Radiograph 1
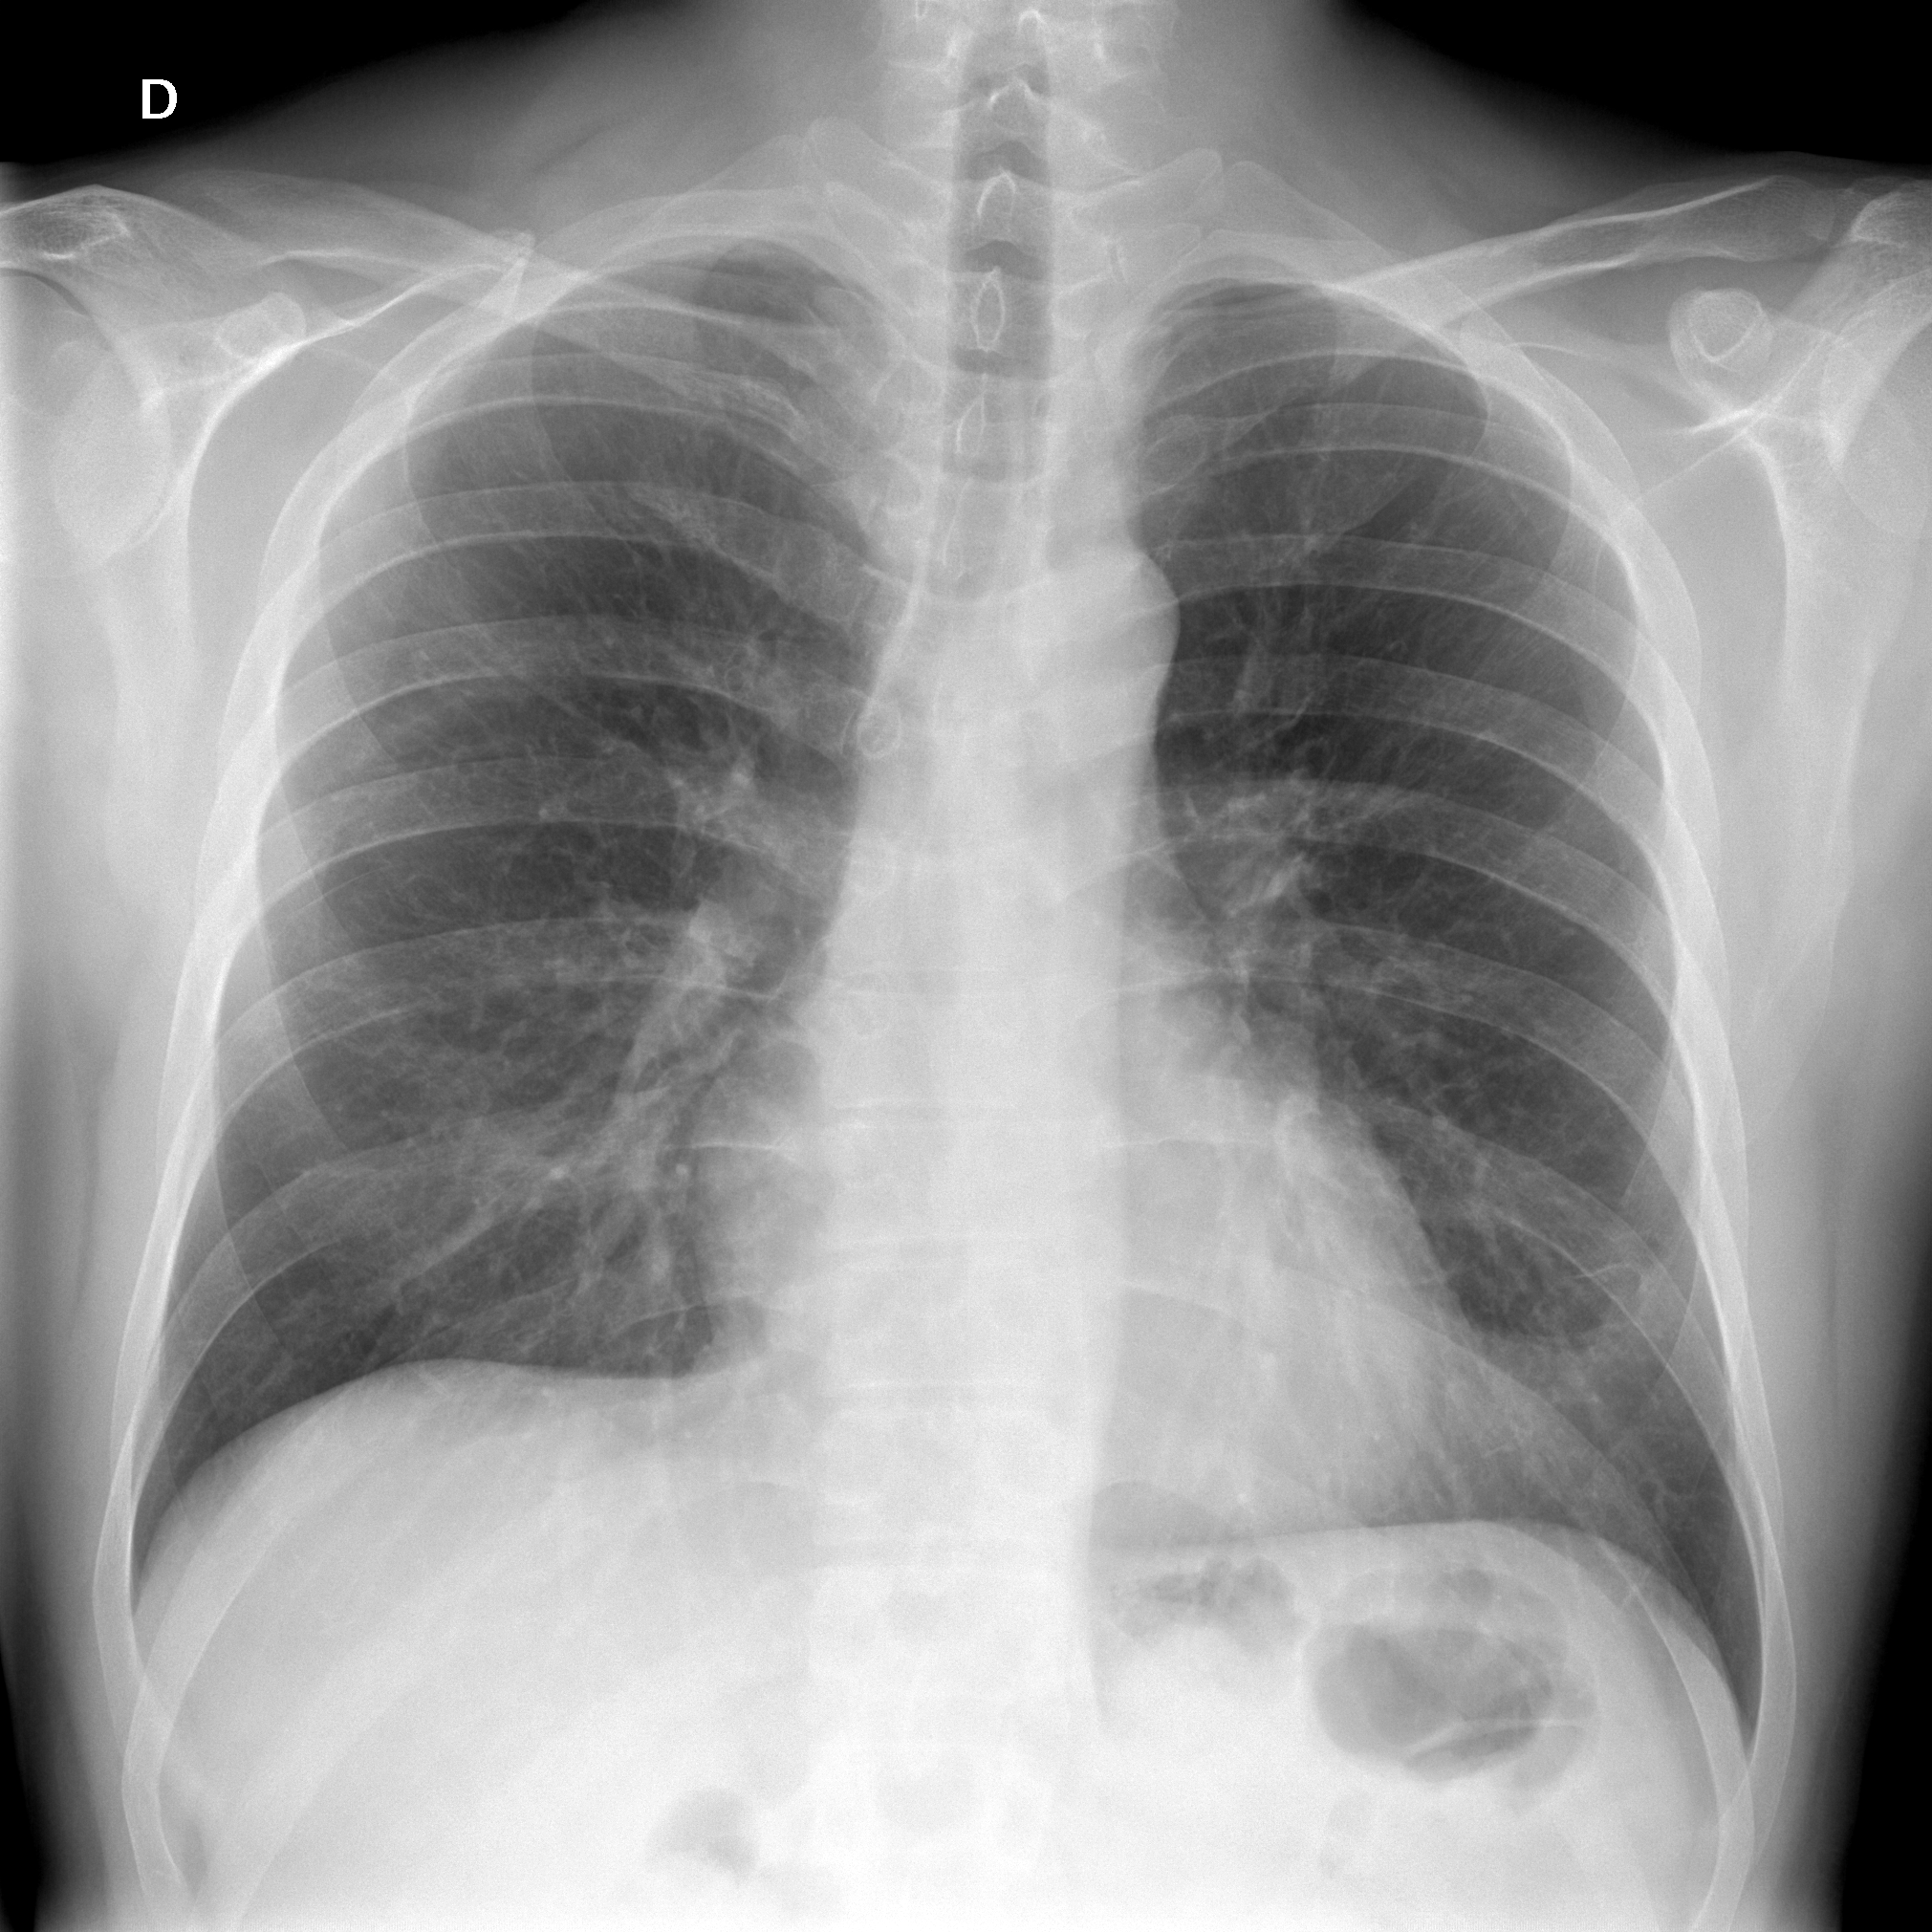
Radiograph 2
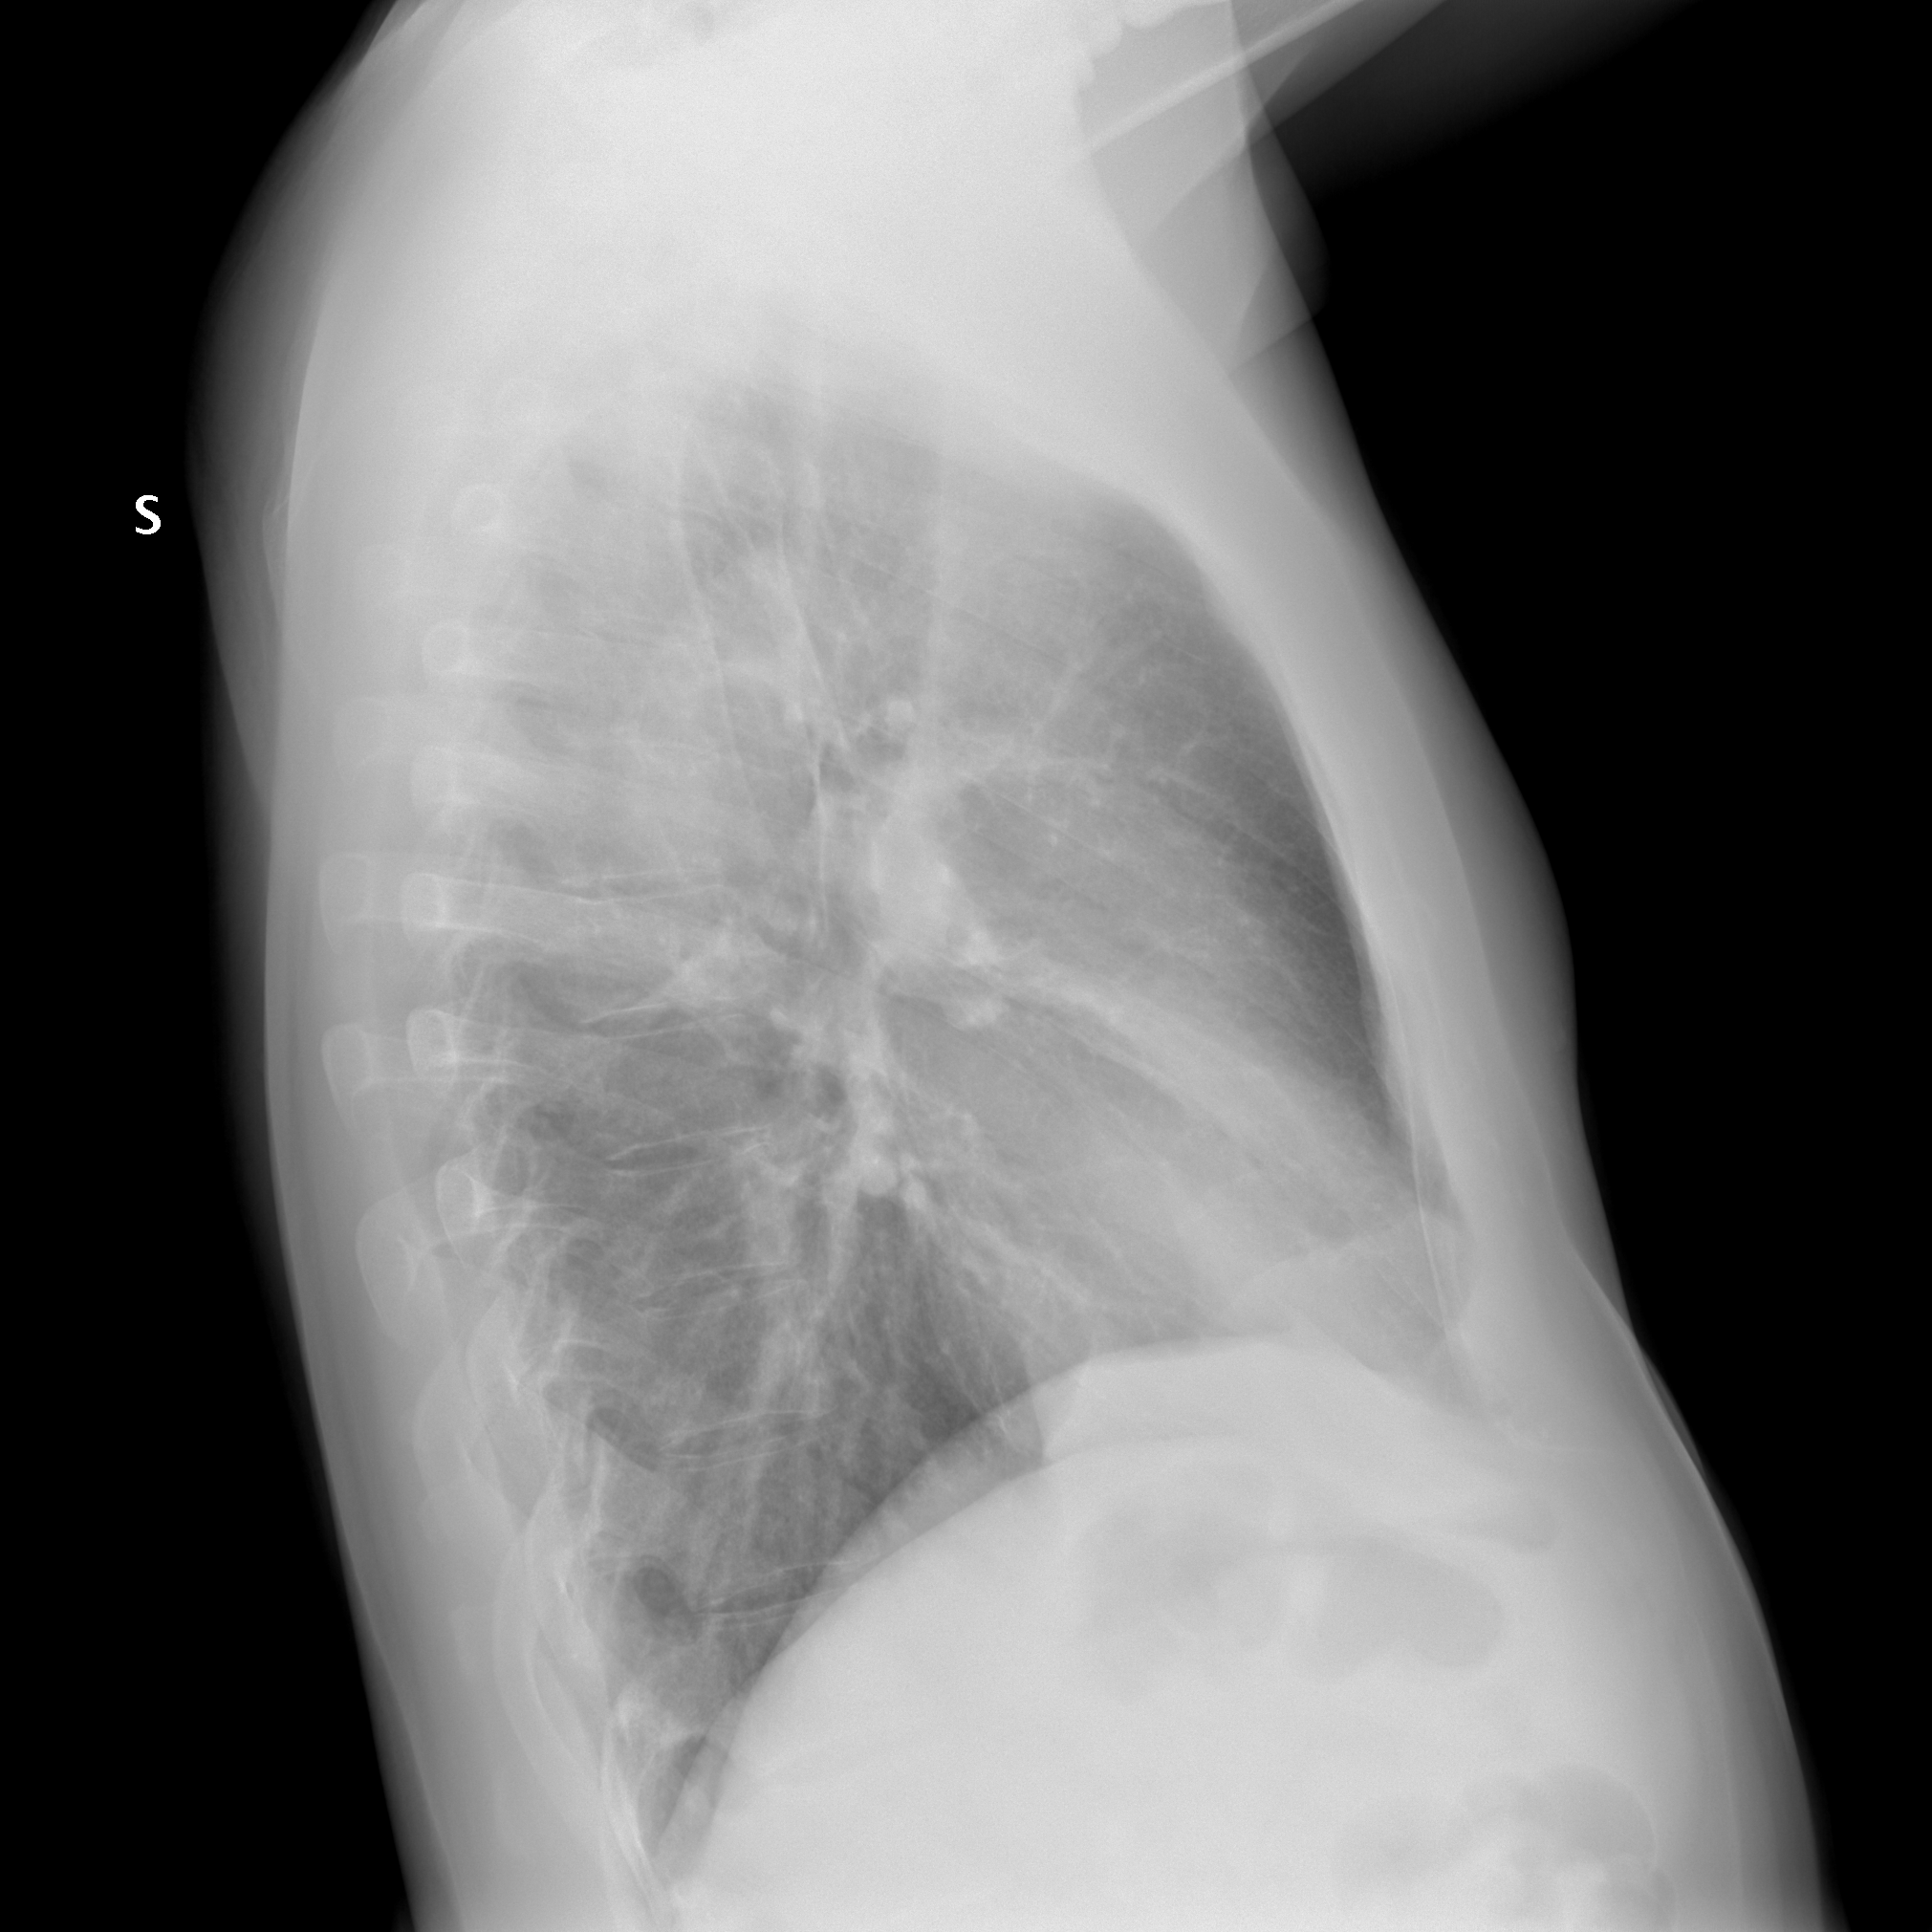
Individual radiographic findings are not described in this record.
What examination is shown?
Chest X-ray, two images: PA (Radiograph 1), lateral (Radiograph 2).
A nasopharyngeal swab did not detect SARS-CoV-2 in this patient.
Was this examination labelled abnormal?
No. No apparent lung pathology was recorded.